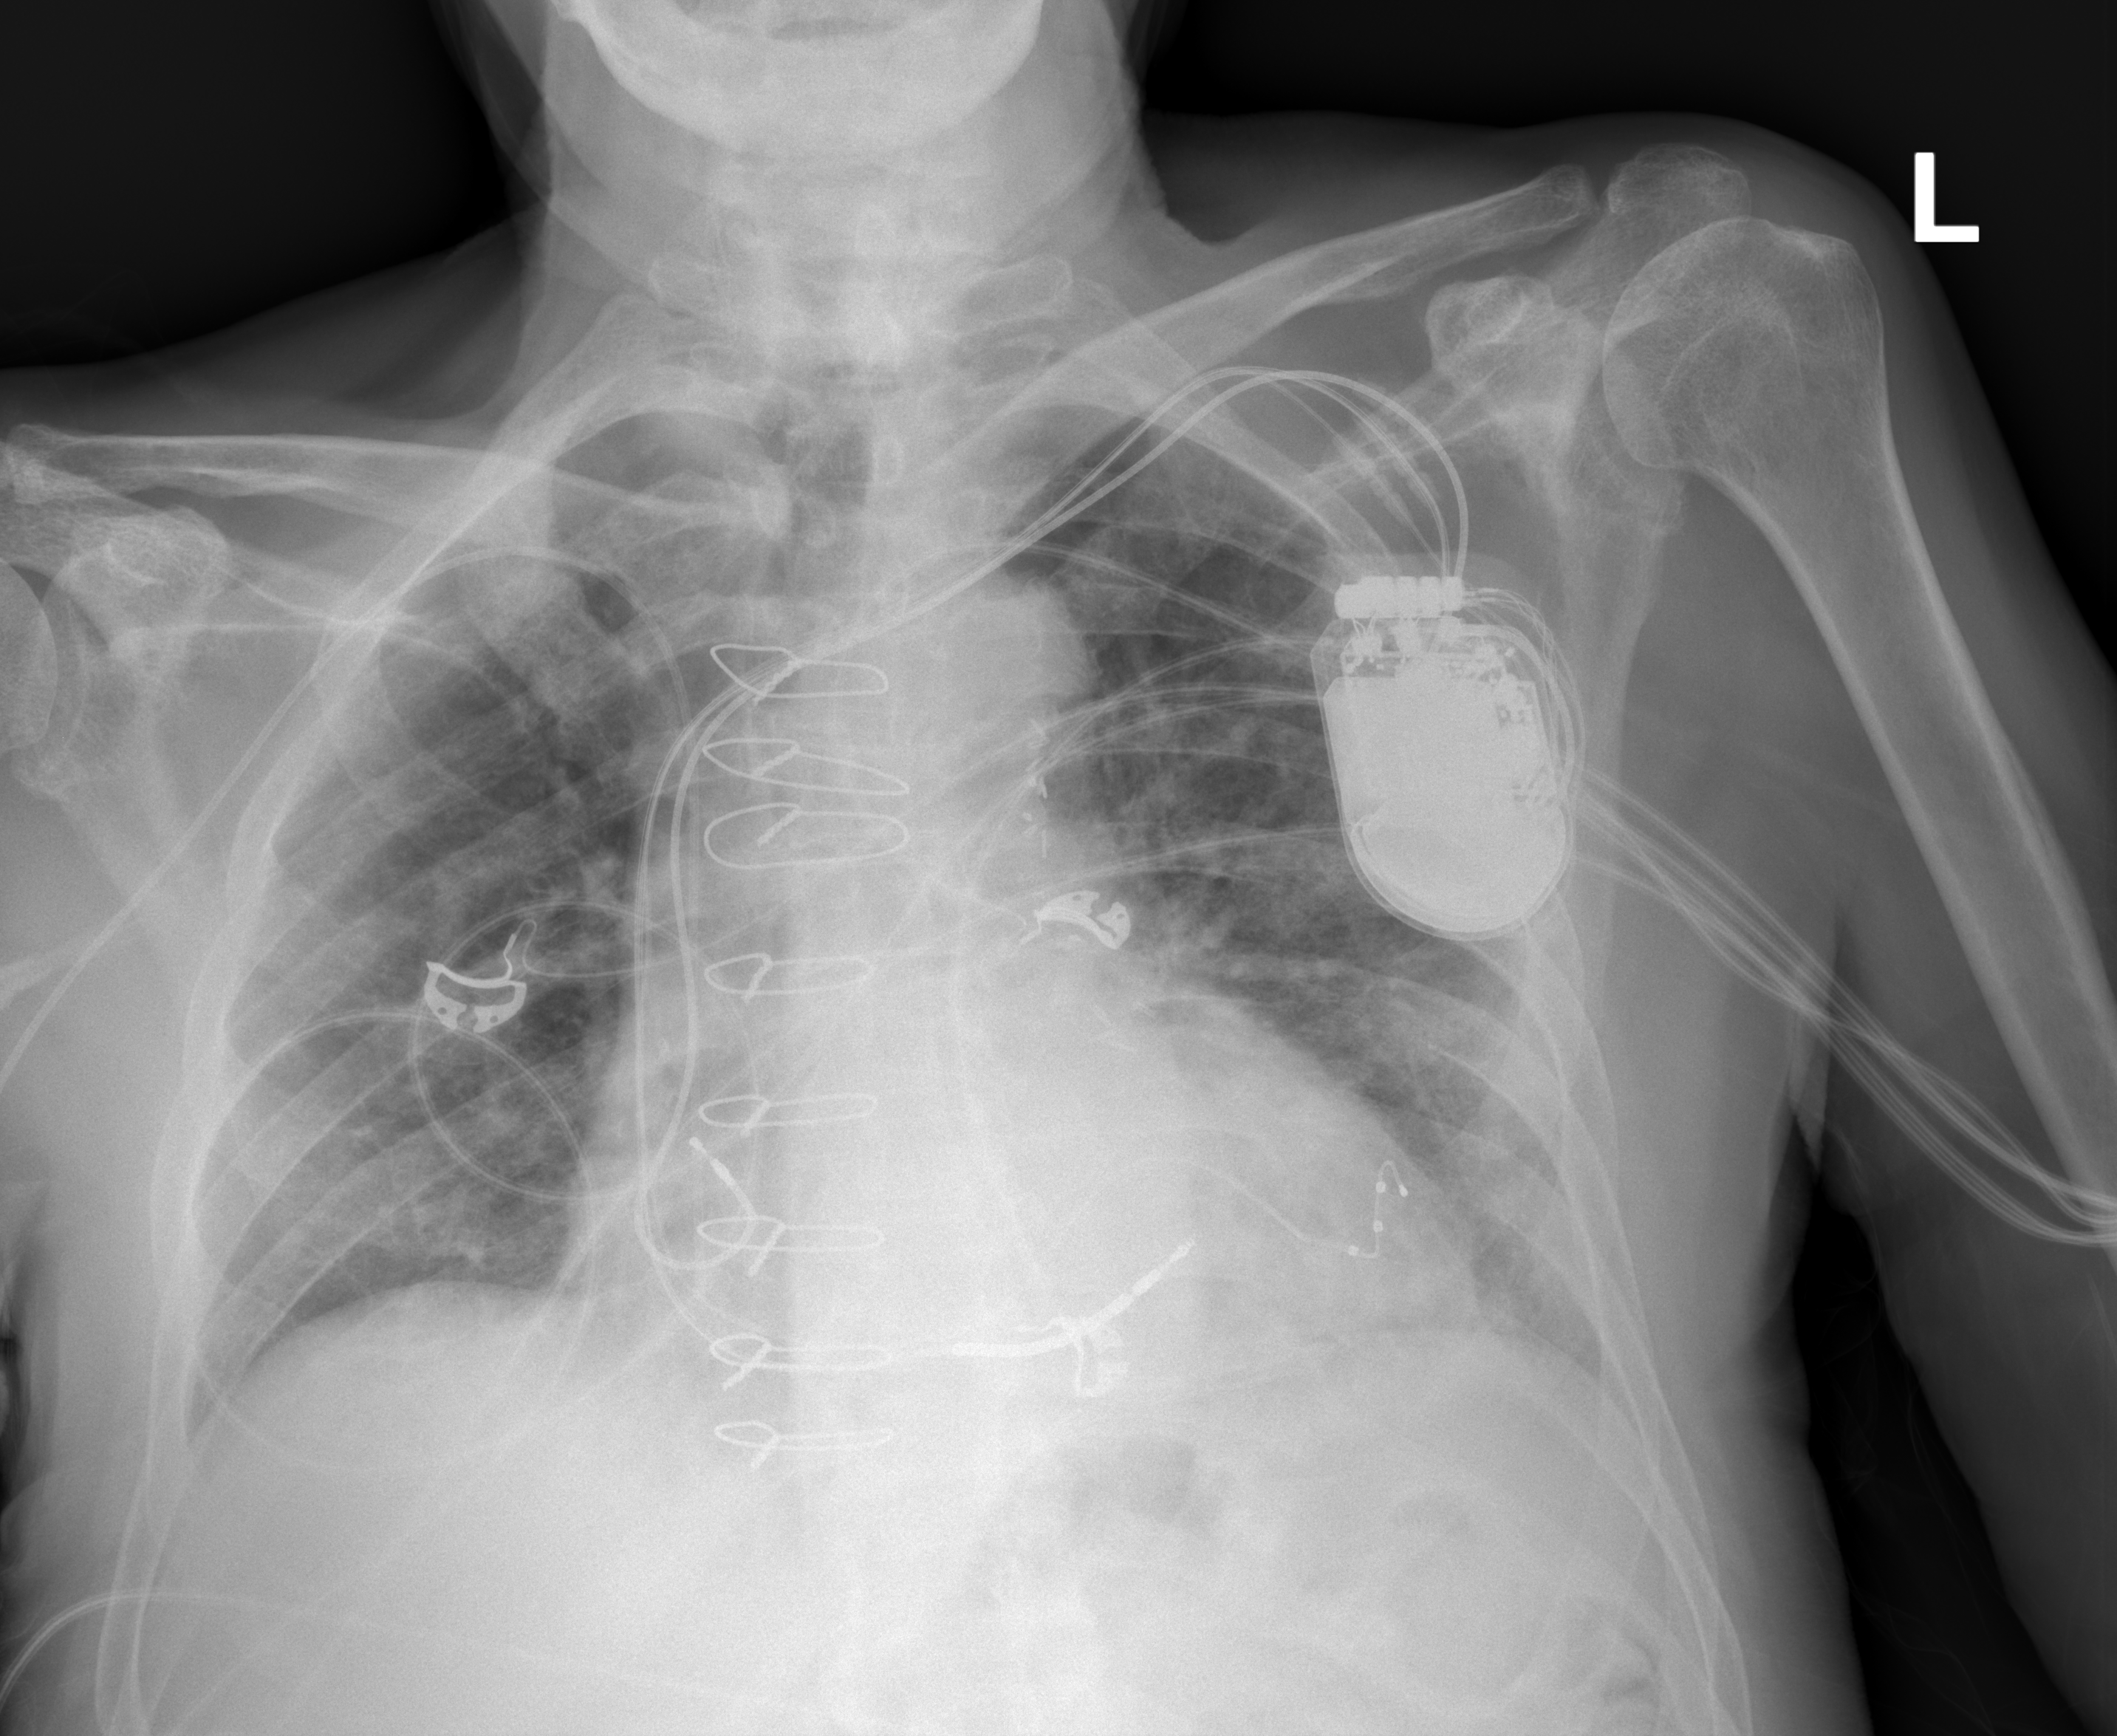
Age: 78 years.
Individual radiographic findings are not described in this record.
Examination: chest X-ray
Projection: anteroposterior (AP)
Sex: male
COVID-19 swab: positive (virus detected)
Recorded assessment: abnormal finding present